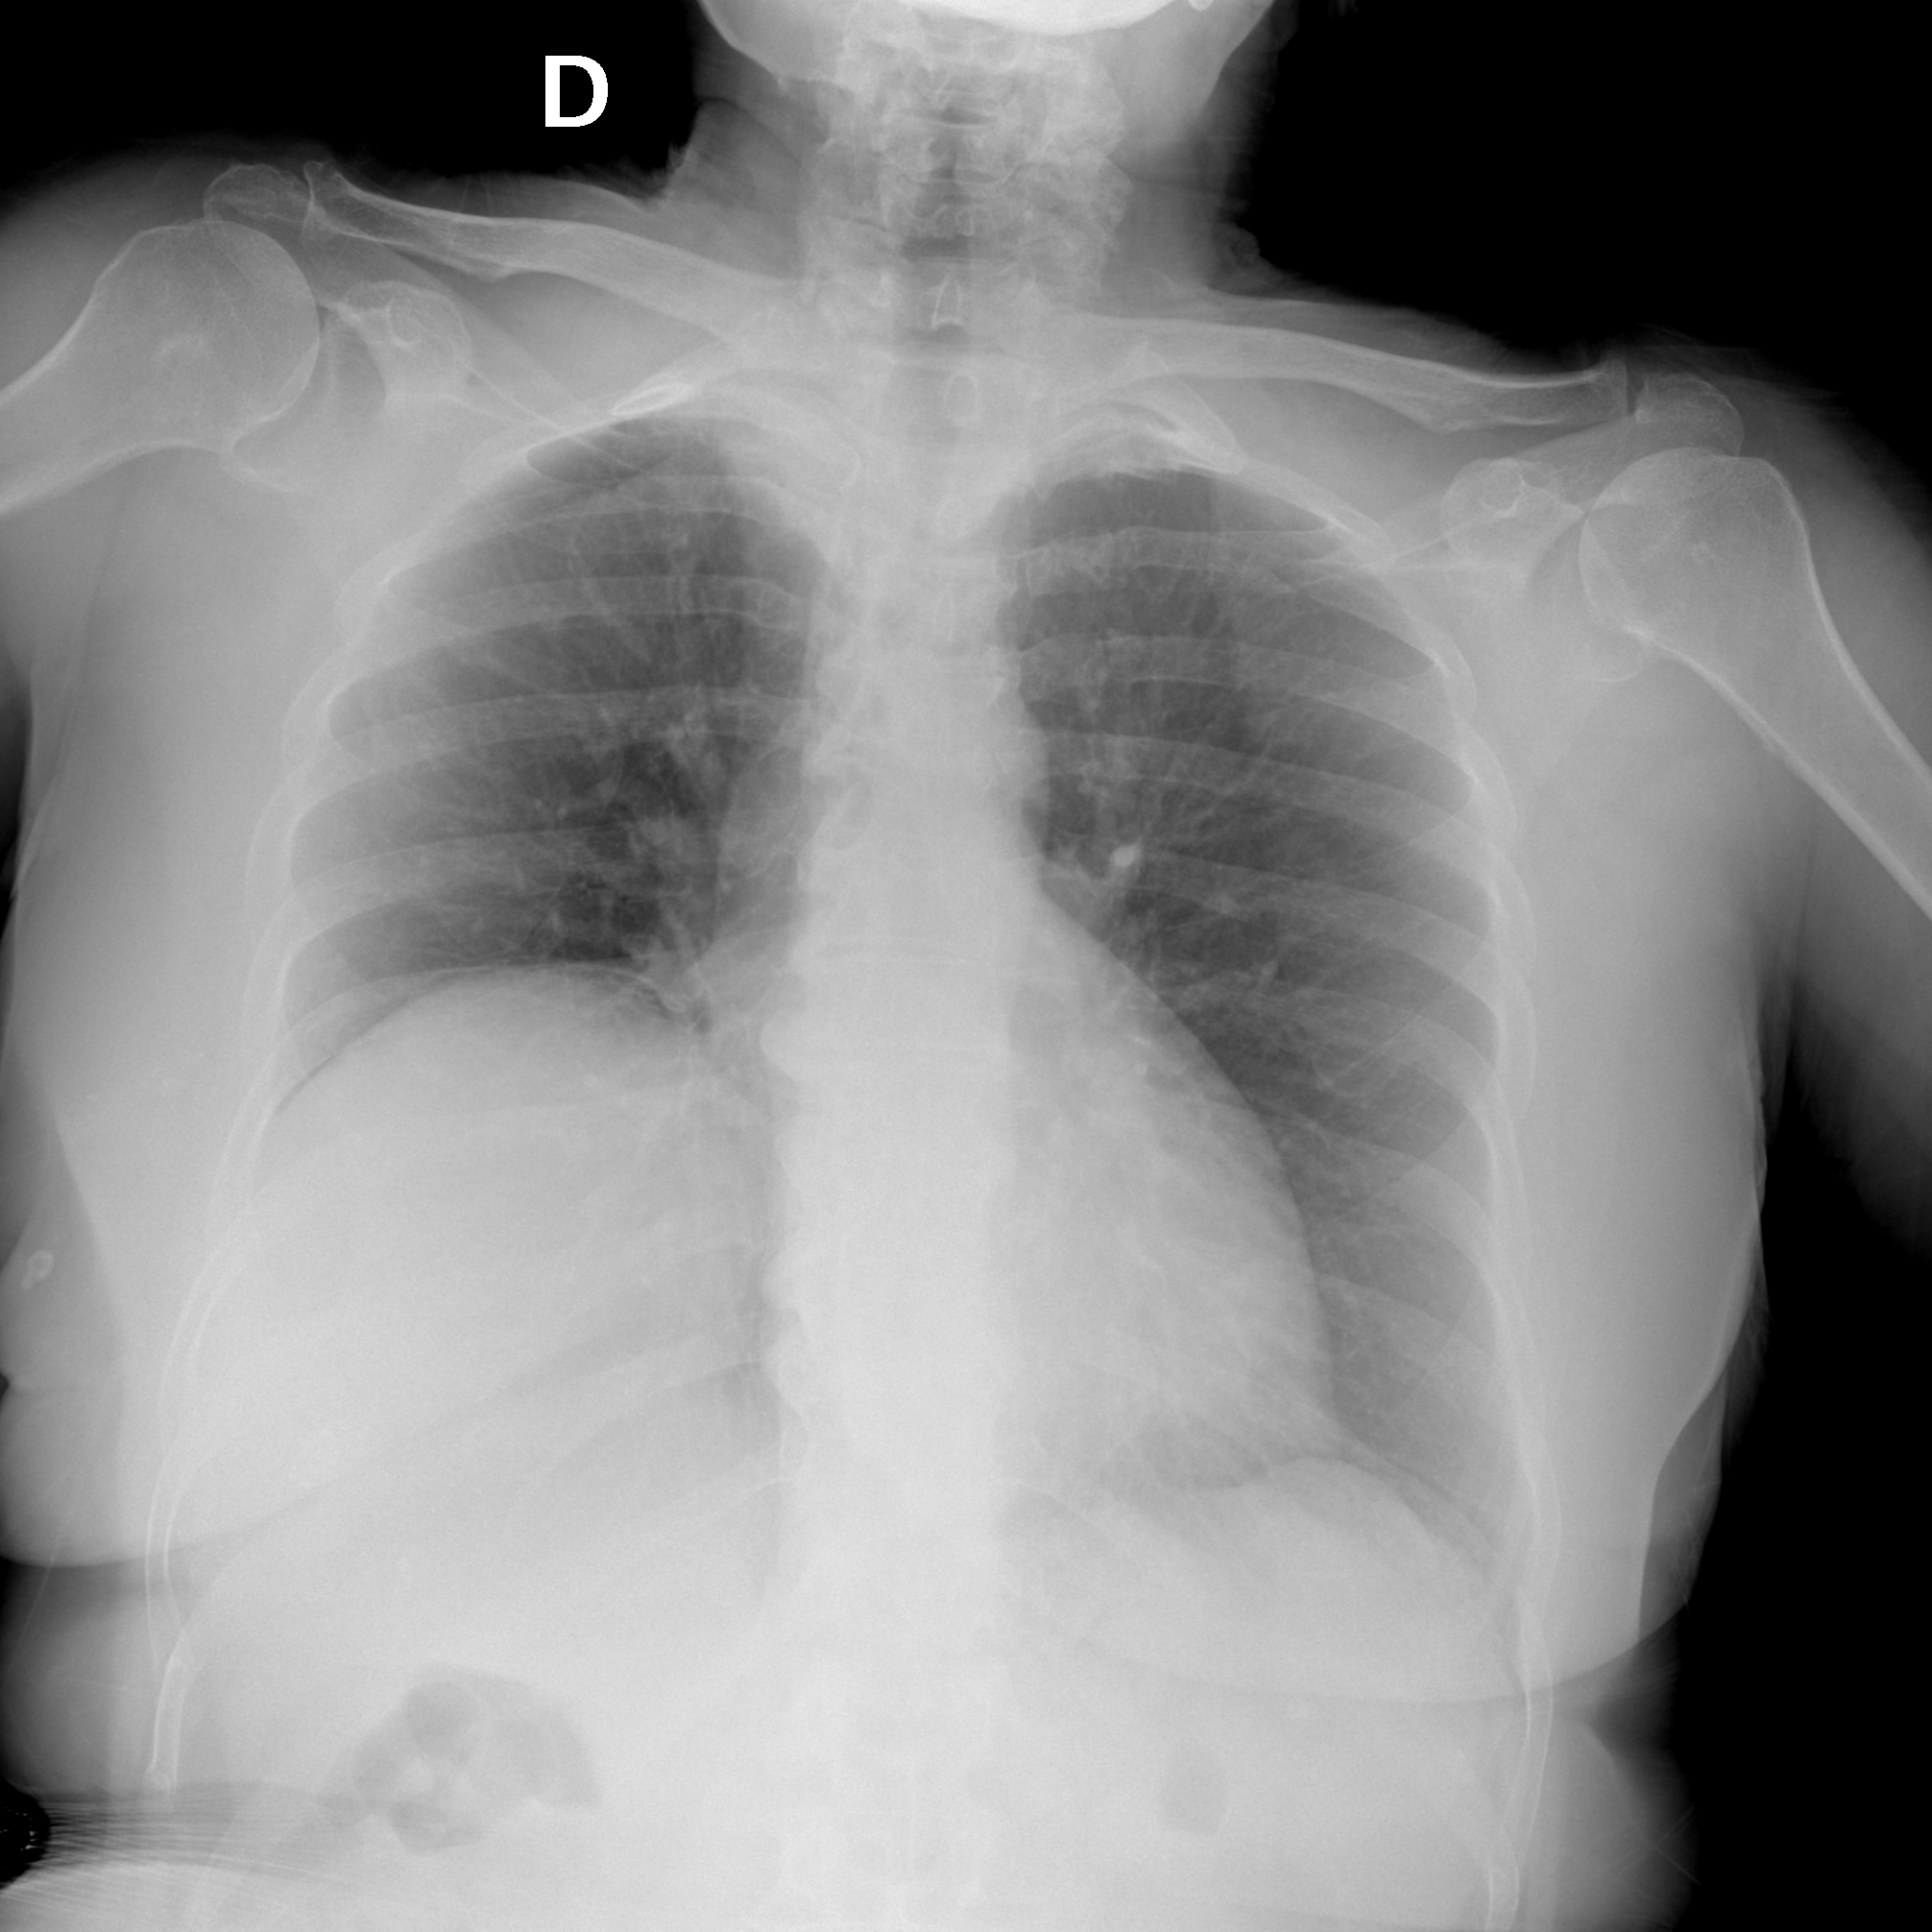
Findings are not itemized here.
Radiograph of the thorax, AP projection.
The nasopharyngeal swab was positive for SARS-CoV-2.